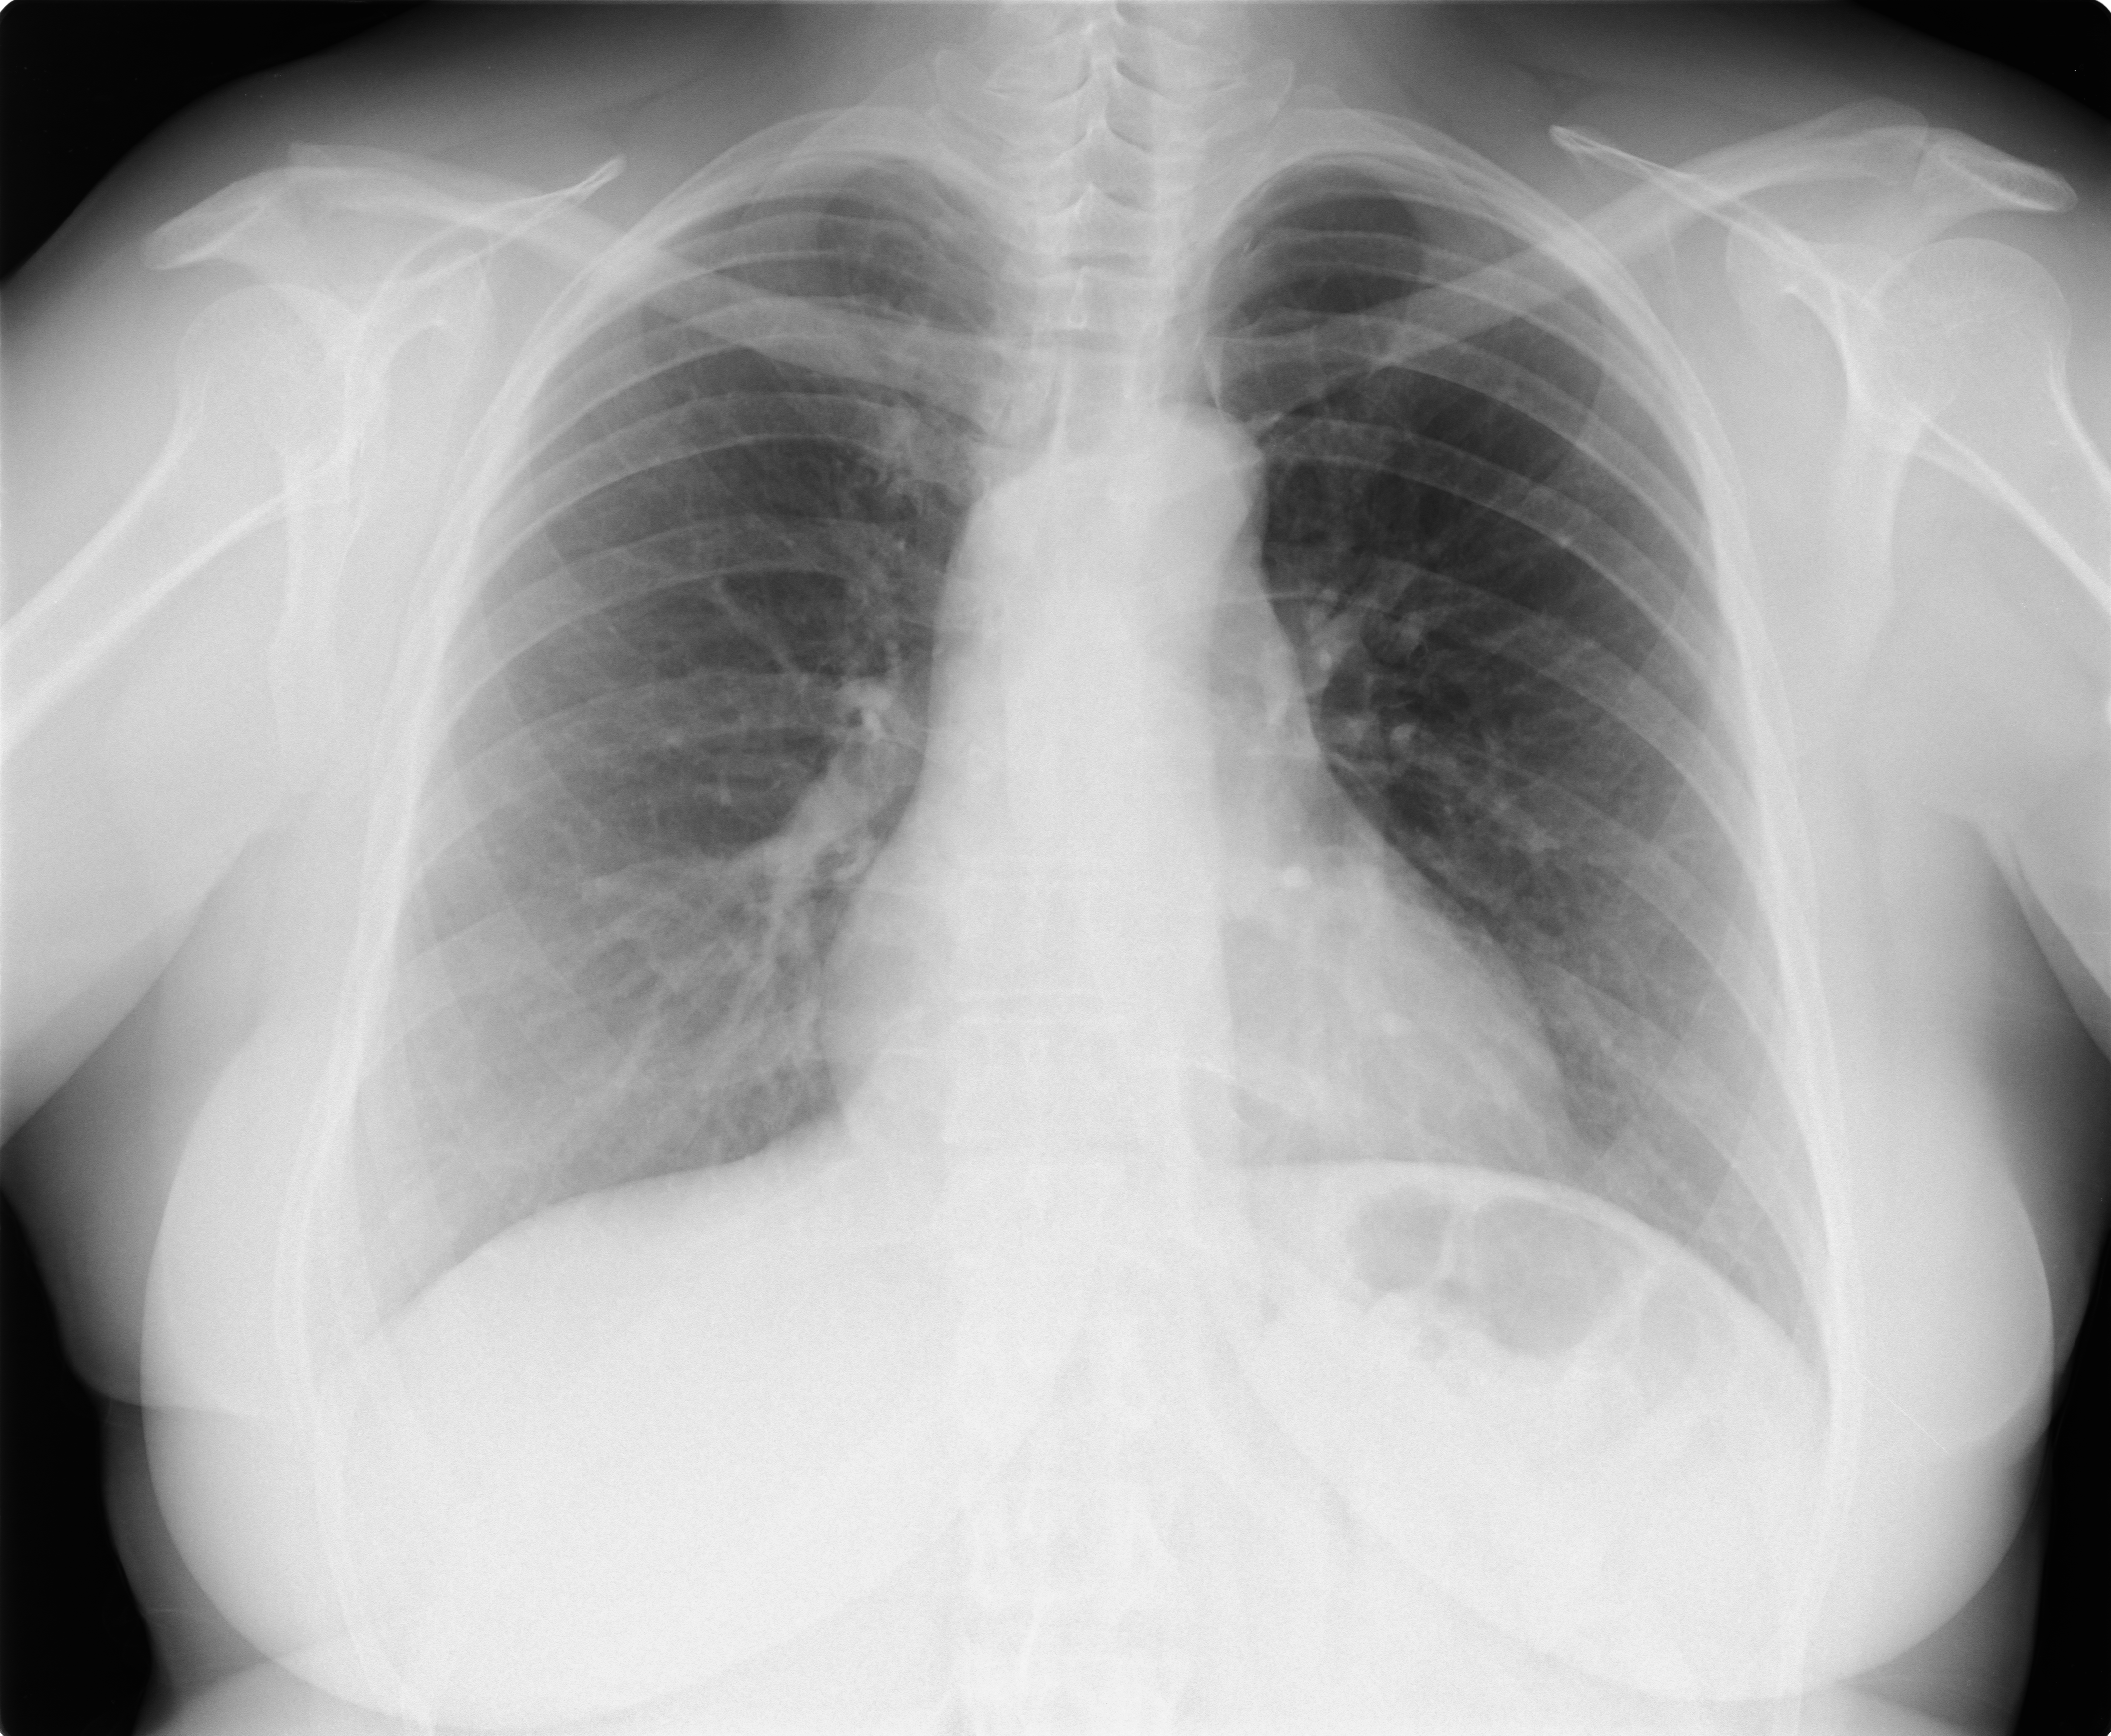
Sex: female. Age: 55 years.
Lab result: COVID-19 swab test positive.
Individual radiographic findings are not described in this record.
This is a radiograph of the chest.
Review by radiologists found no apparent lung pathology.